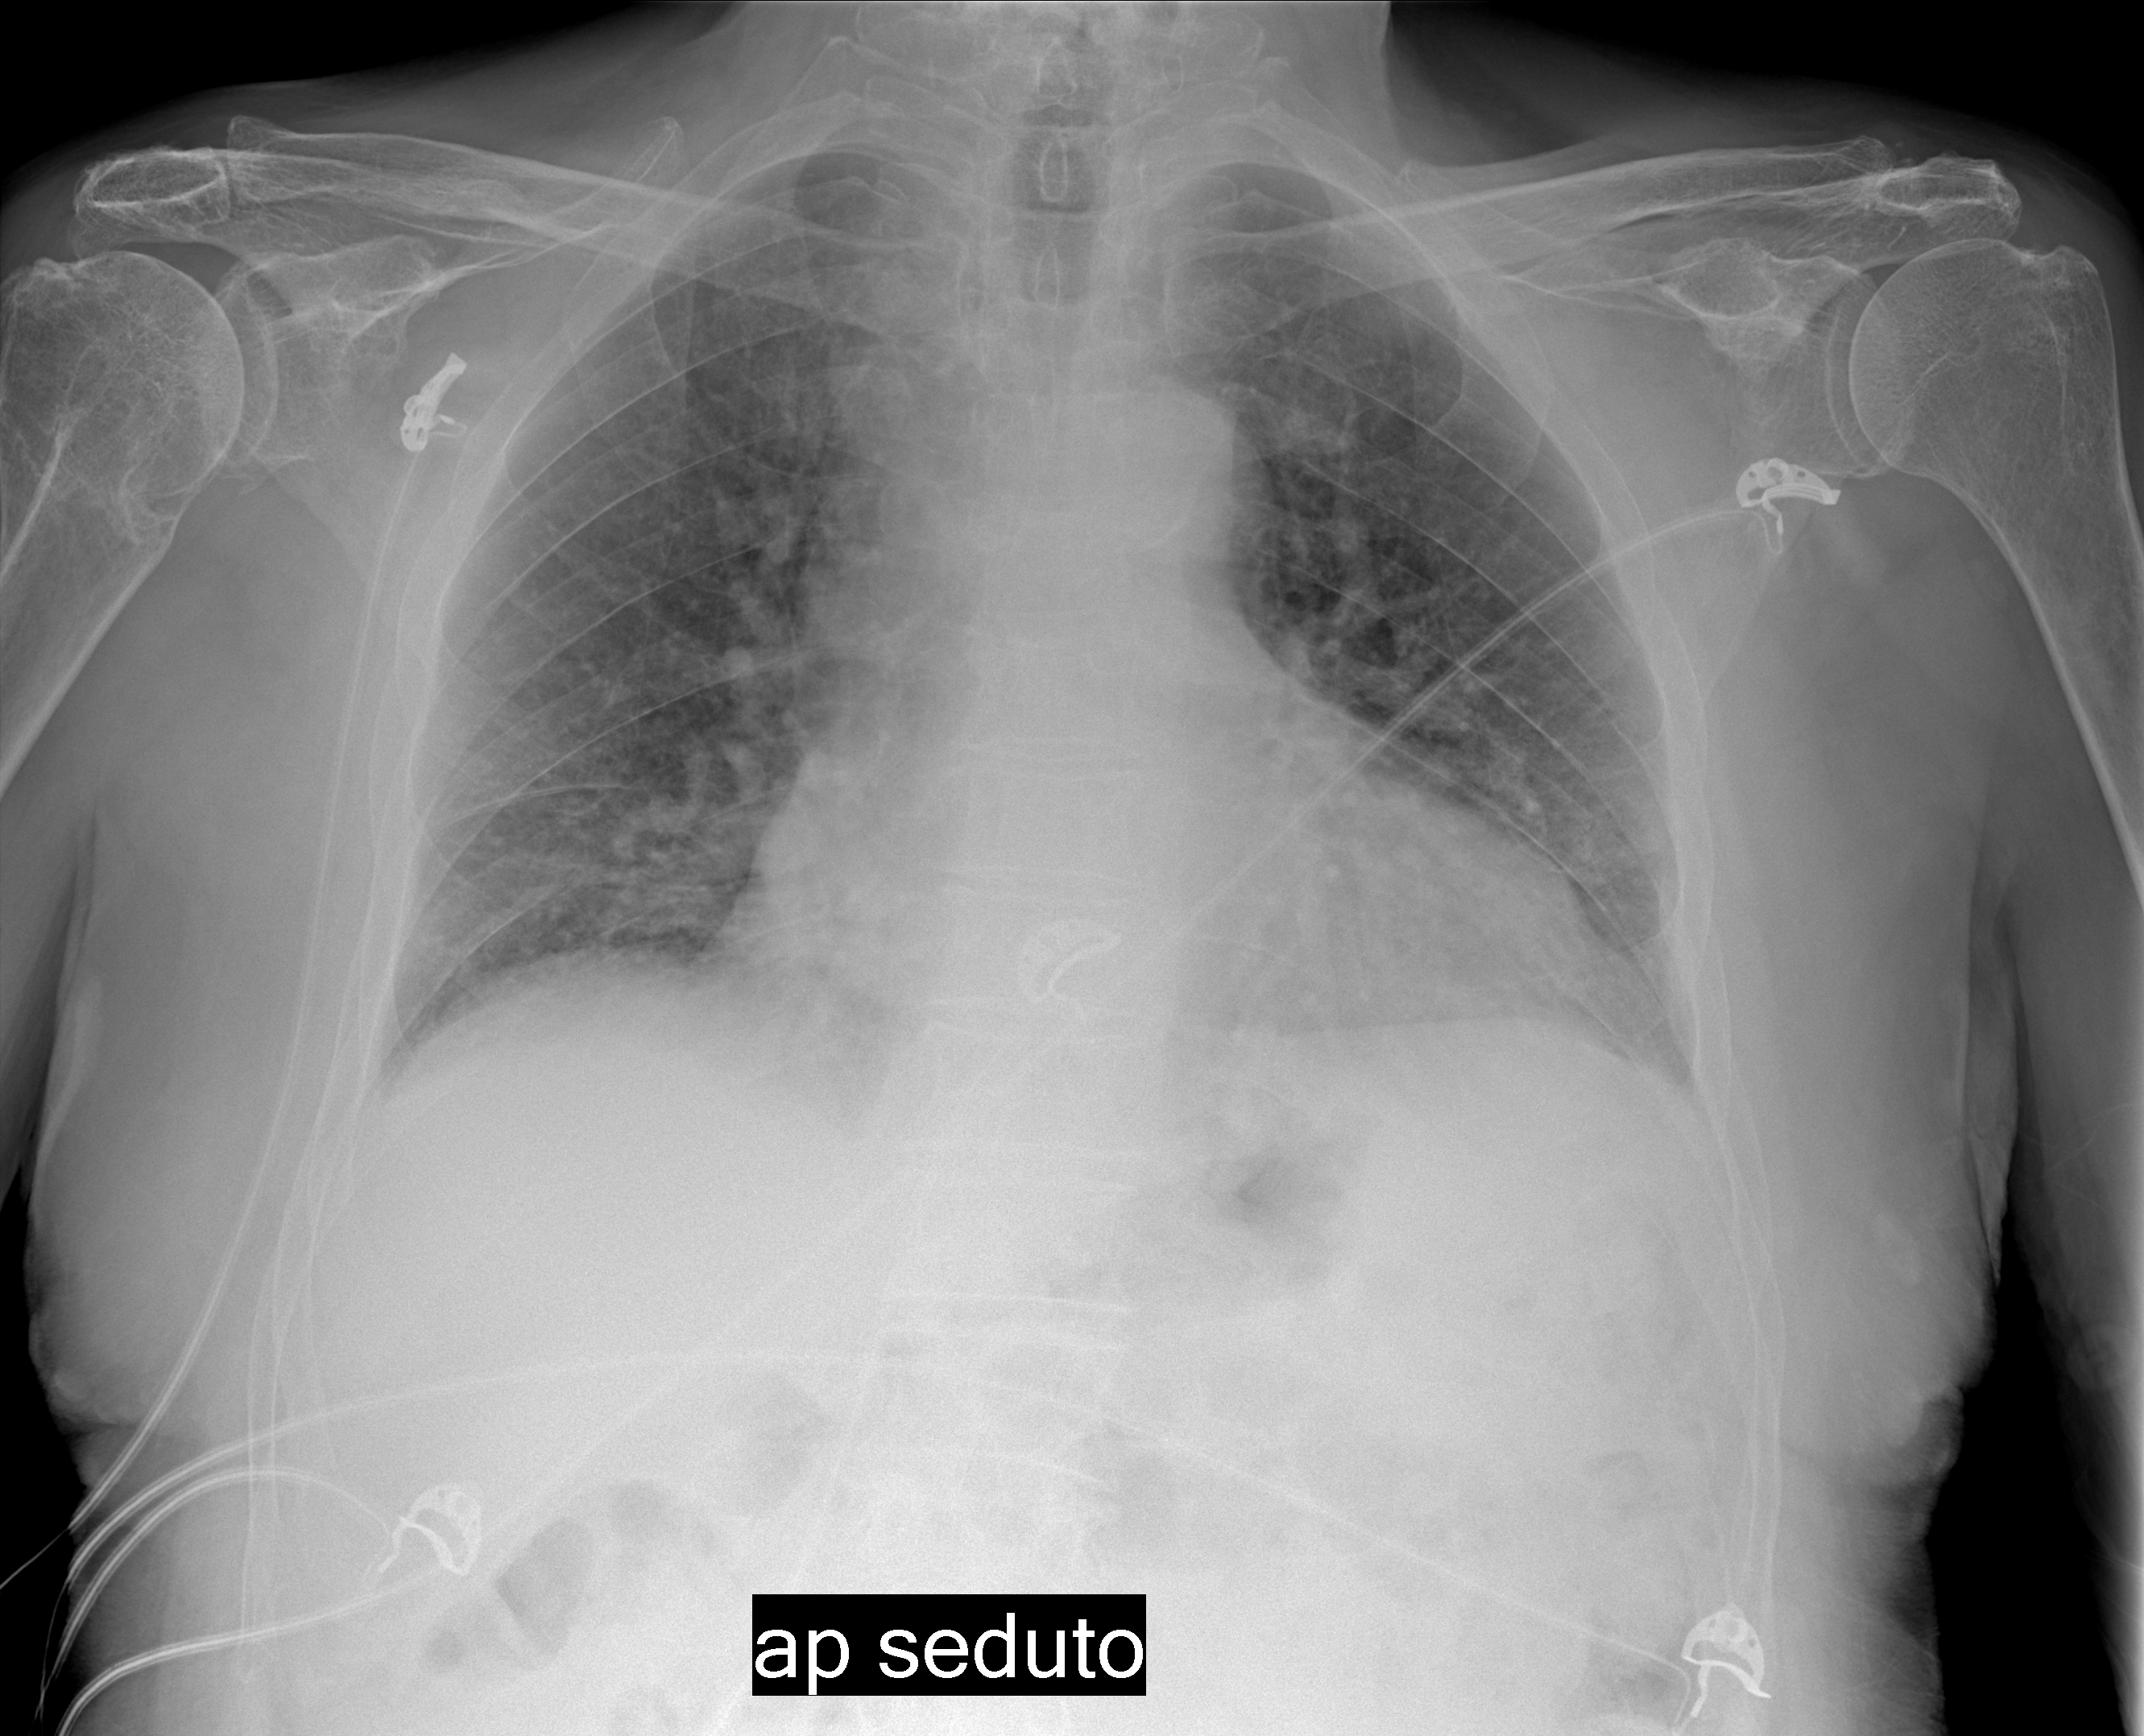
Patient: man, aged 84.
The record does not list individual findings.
CXR, anteroposterior (AP).
SARS-CoV-2 swab:
Positive (virus detected).
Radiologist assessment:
No apparent lung abnormality.